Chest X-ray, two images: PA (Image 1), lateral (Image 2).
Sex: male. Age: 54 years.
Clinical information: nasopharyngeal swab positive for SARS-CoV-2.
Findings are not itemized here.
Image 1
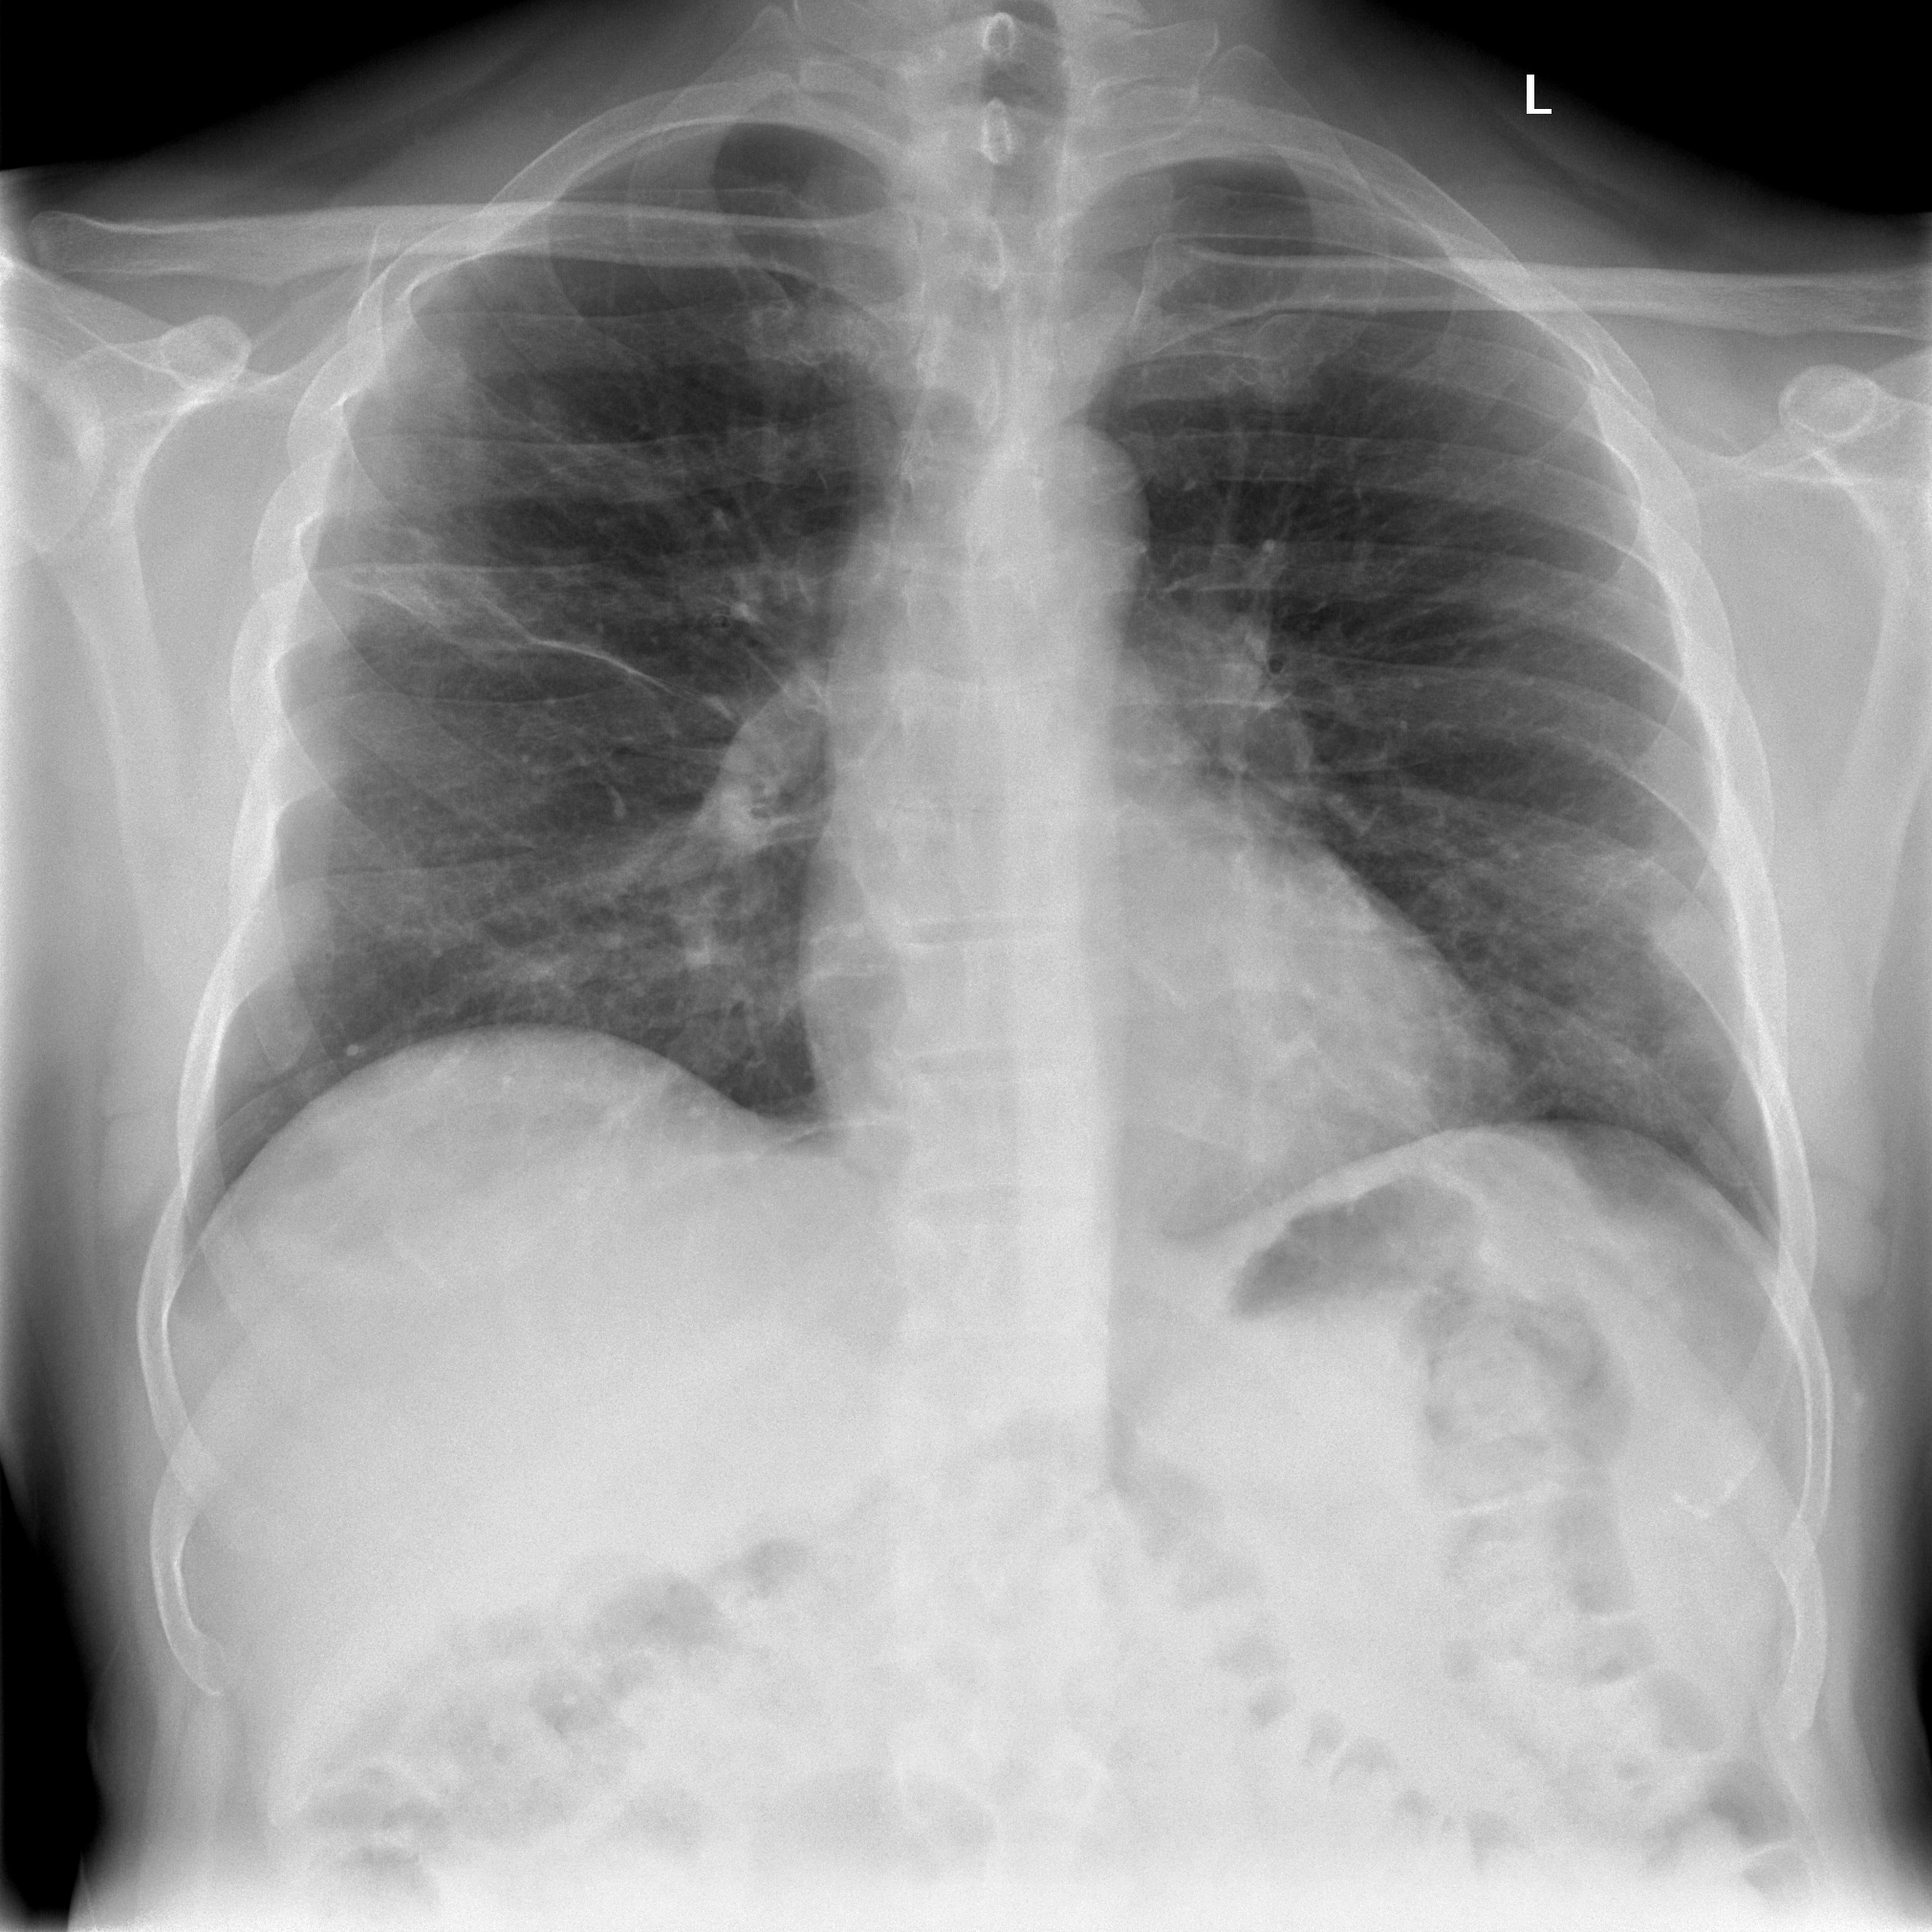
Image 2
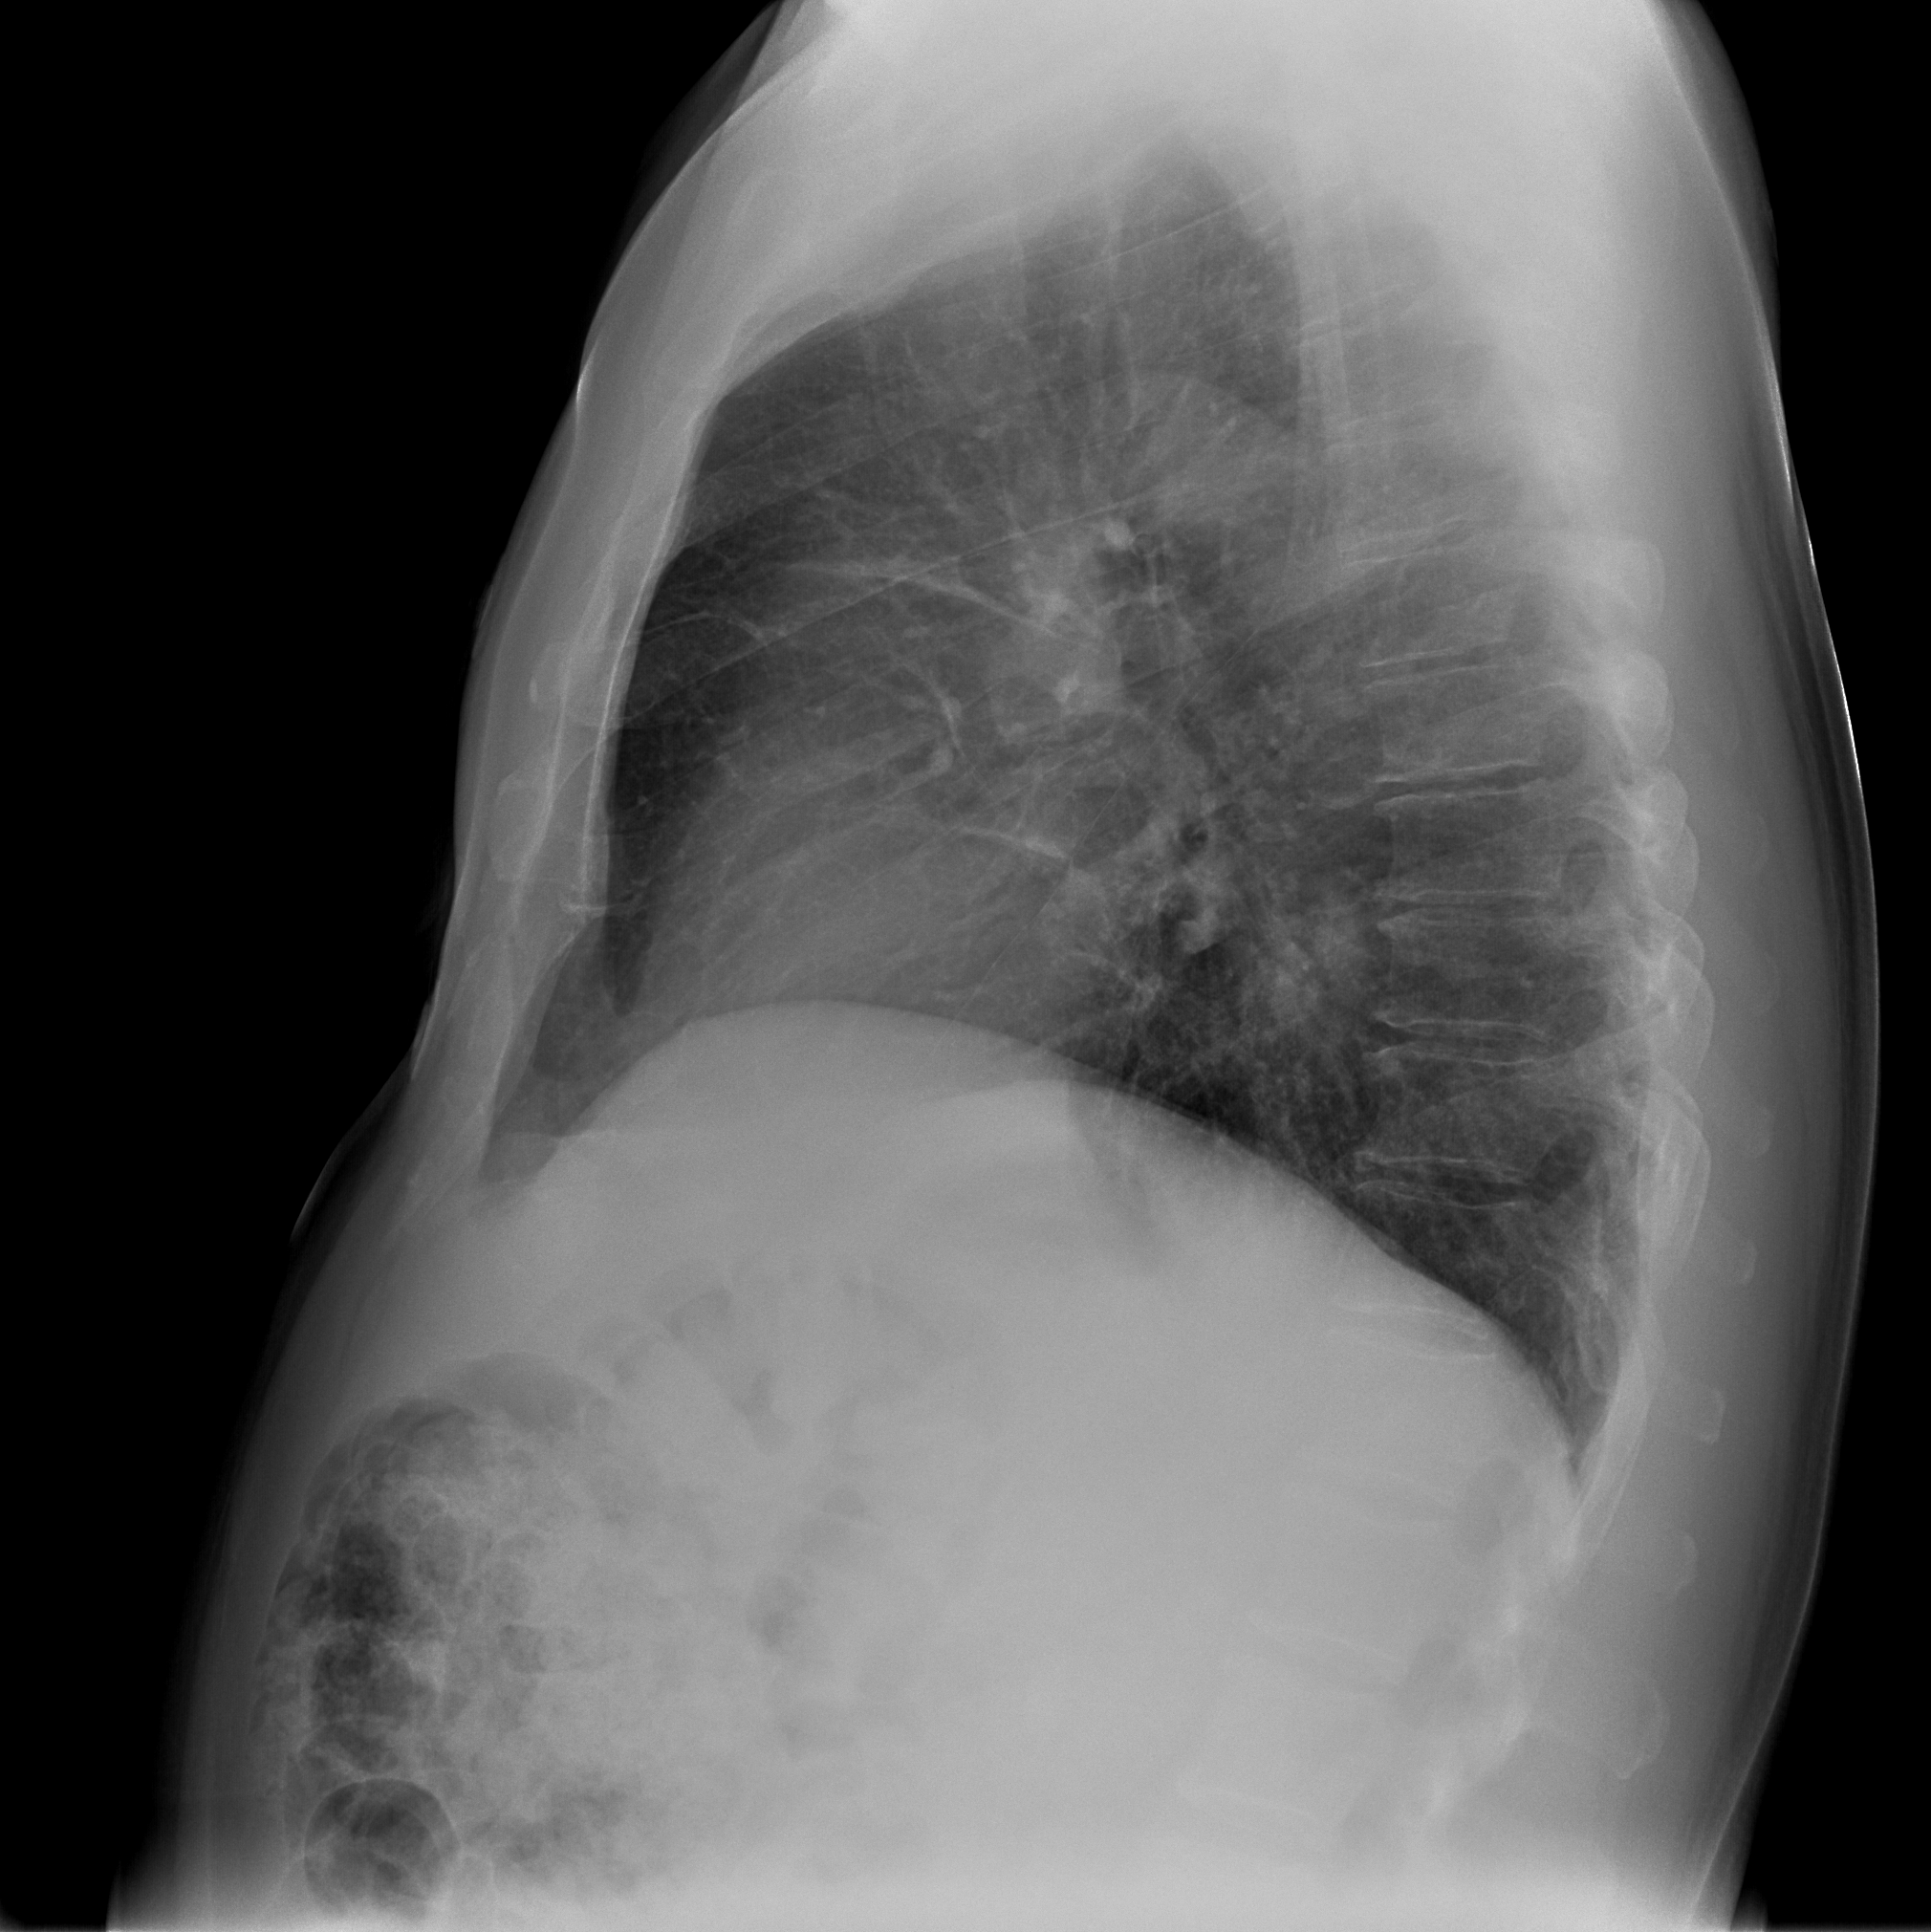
A radiological abnormality was recorded.